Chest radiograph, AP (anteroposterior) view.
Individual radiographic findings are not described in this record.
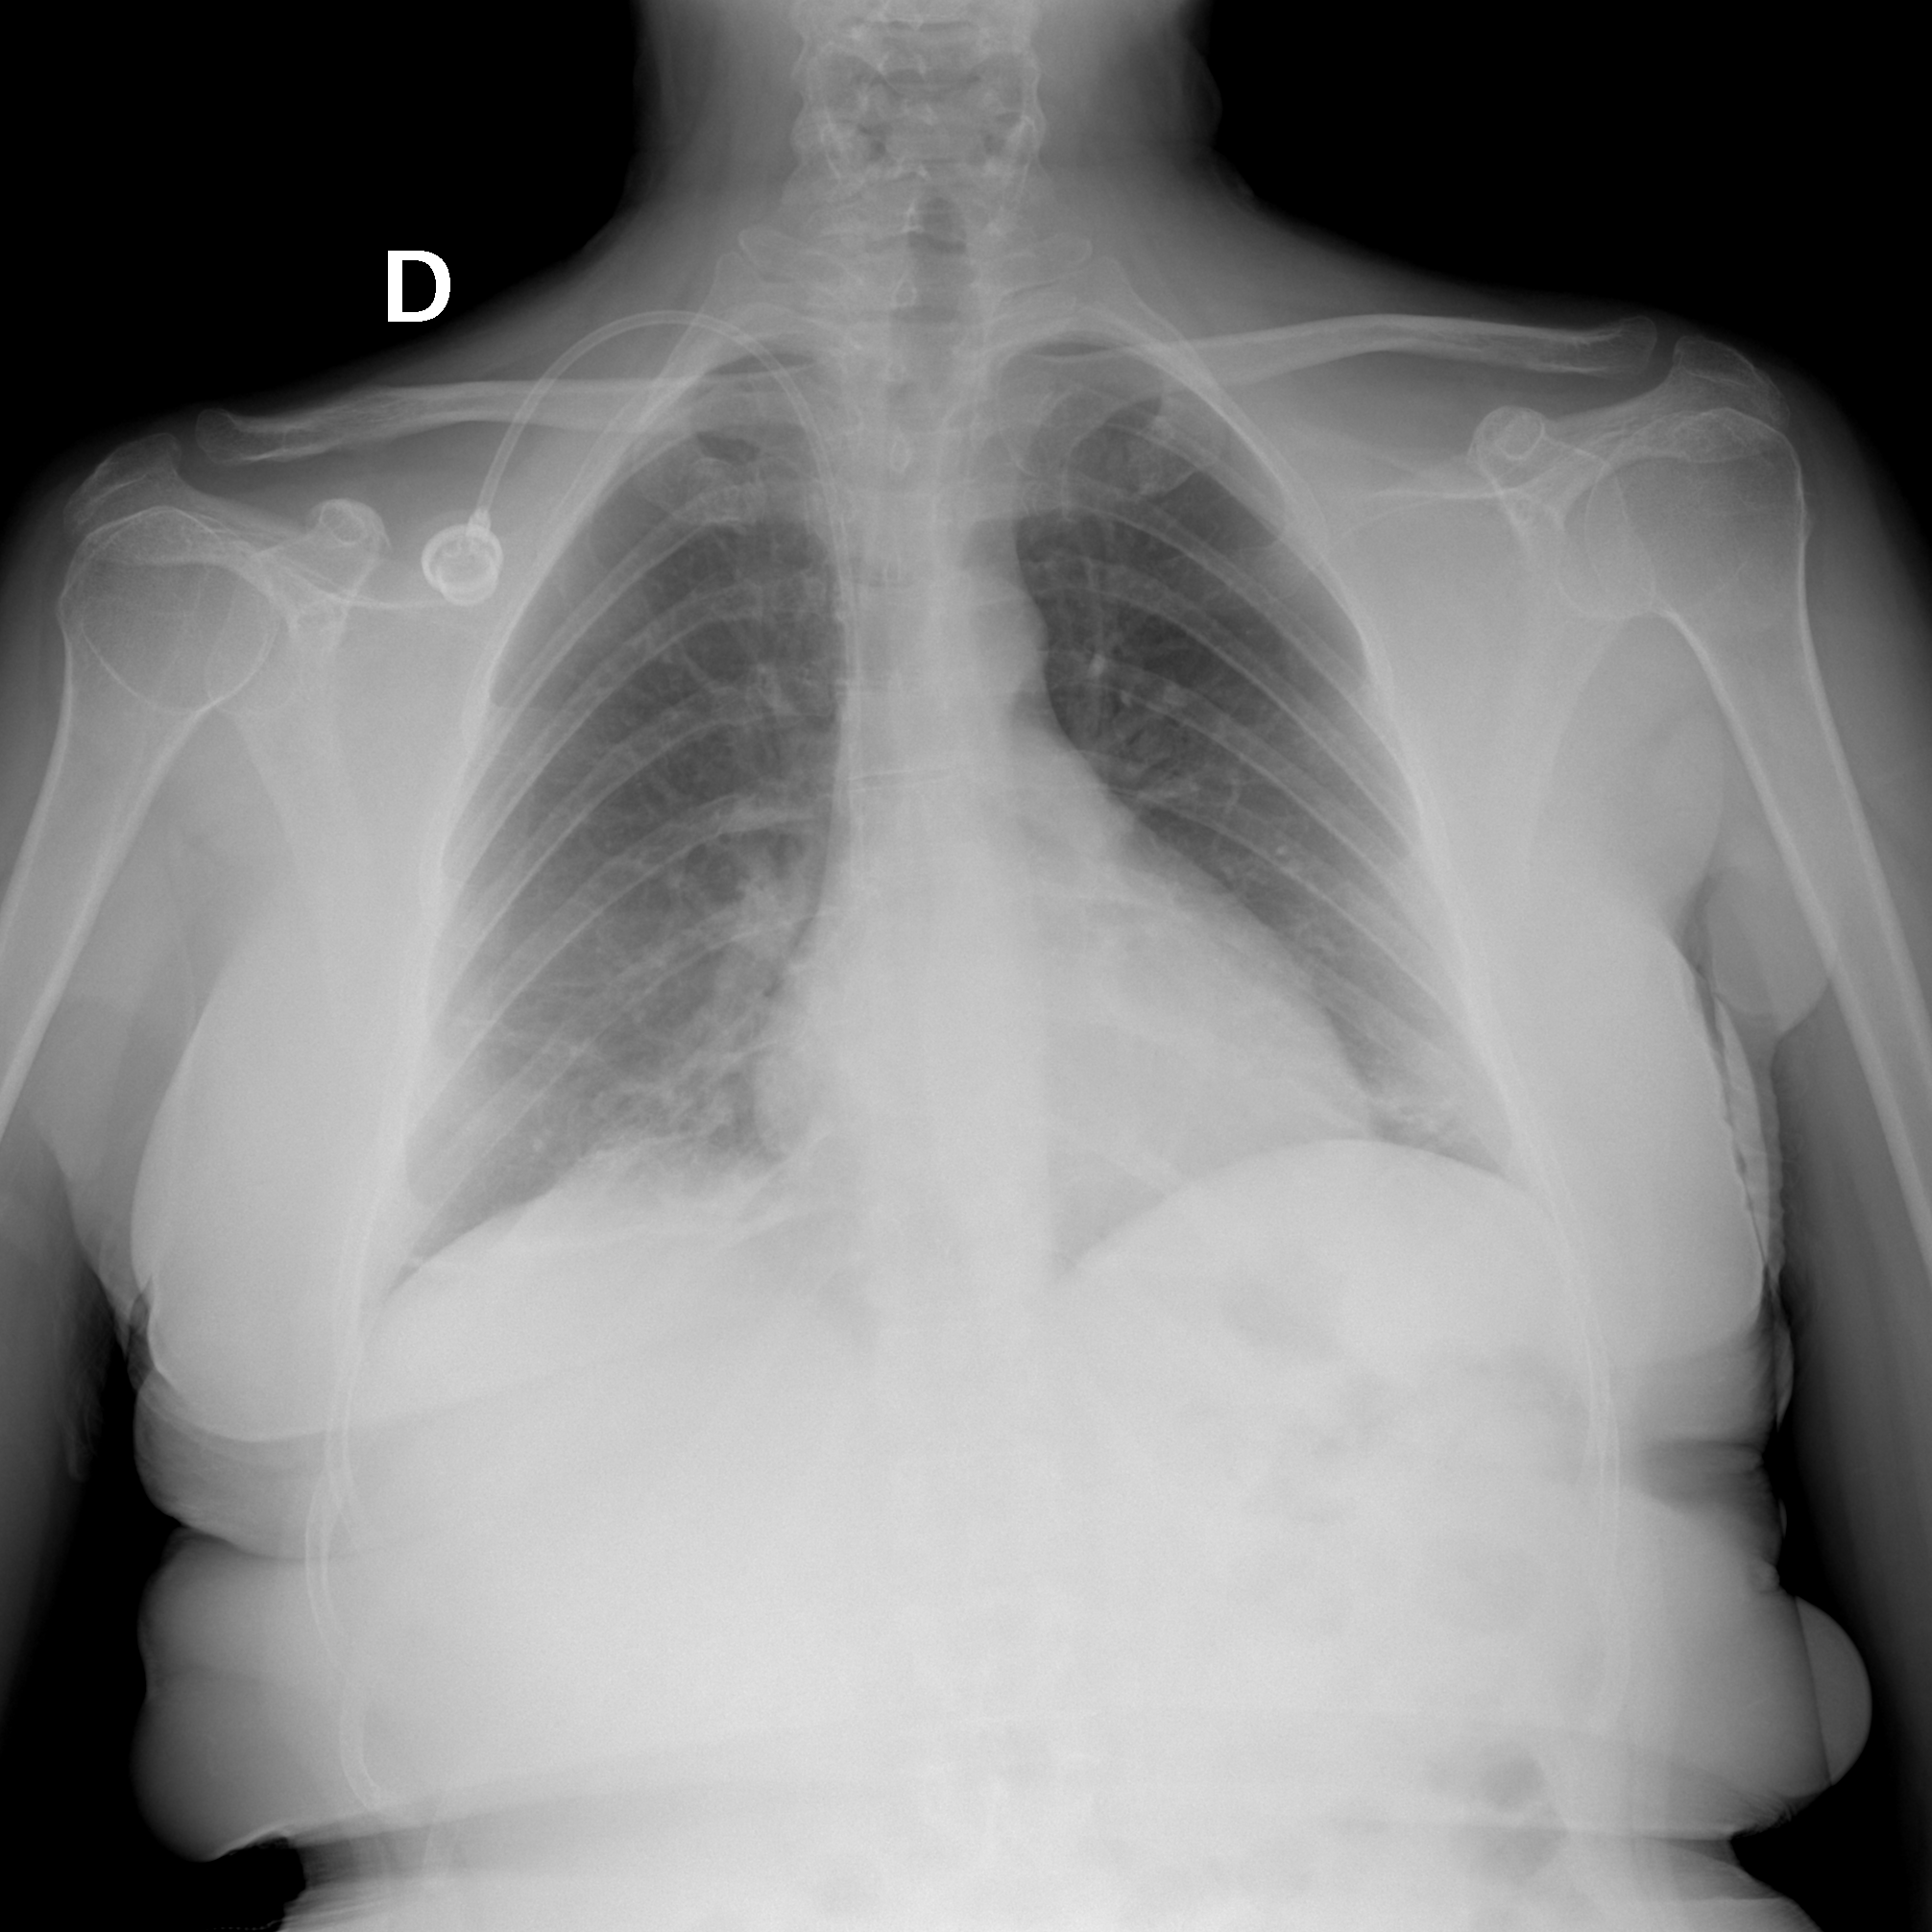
The nasopharyngeal swab was positive for SARS-CoV-2.